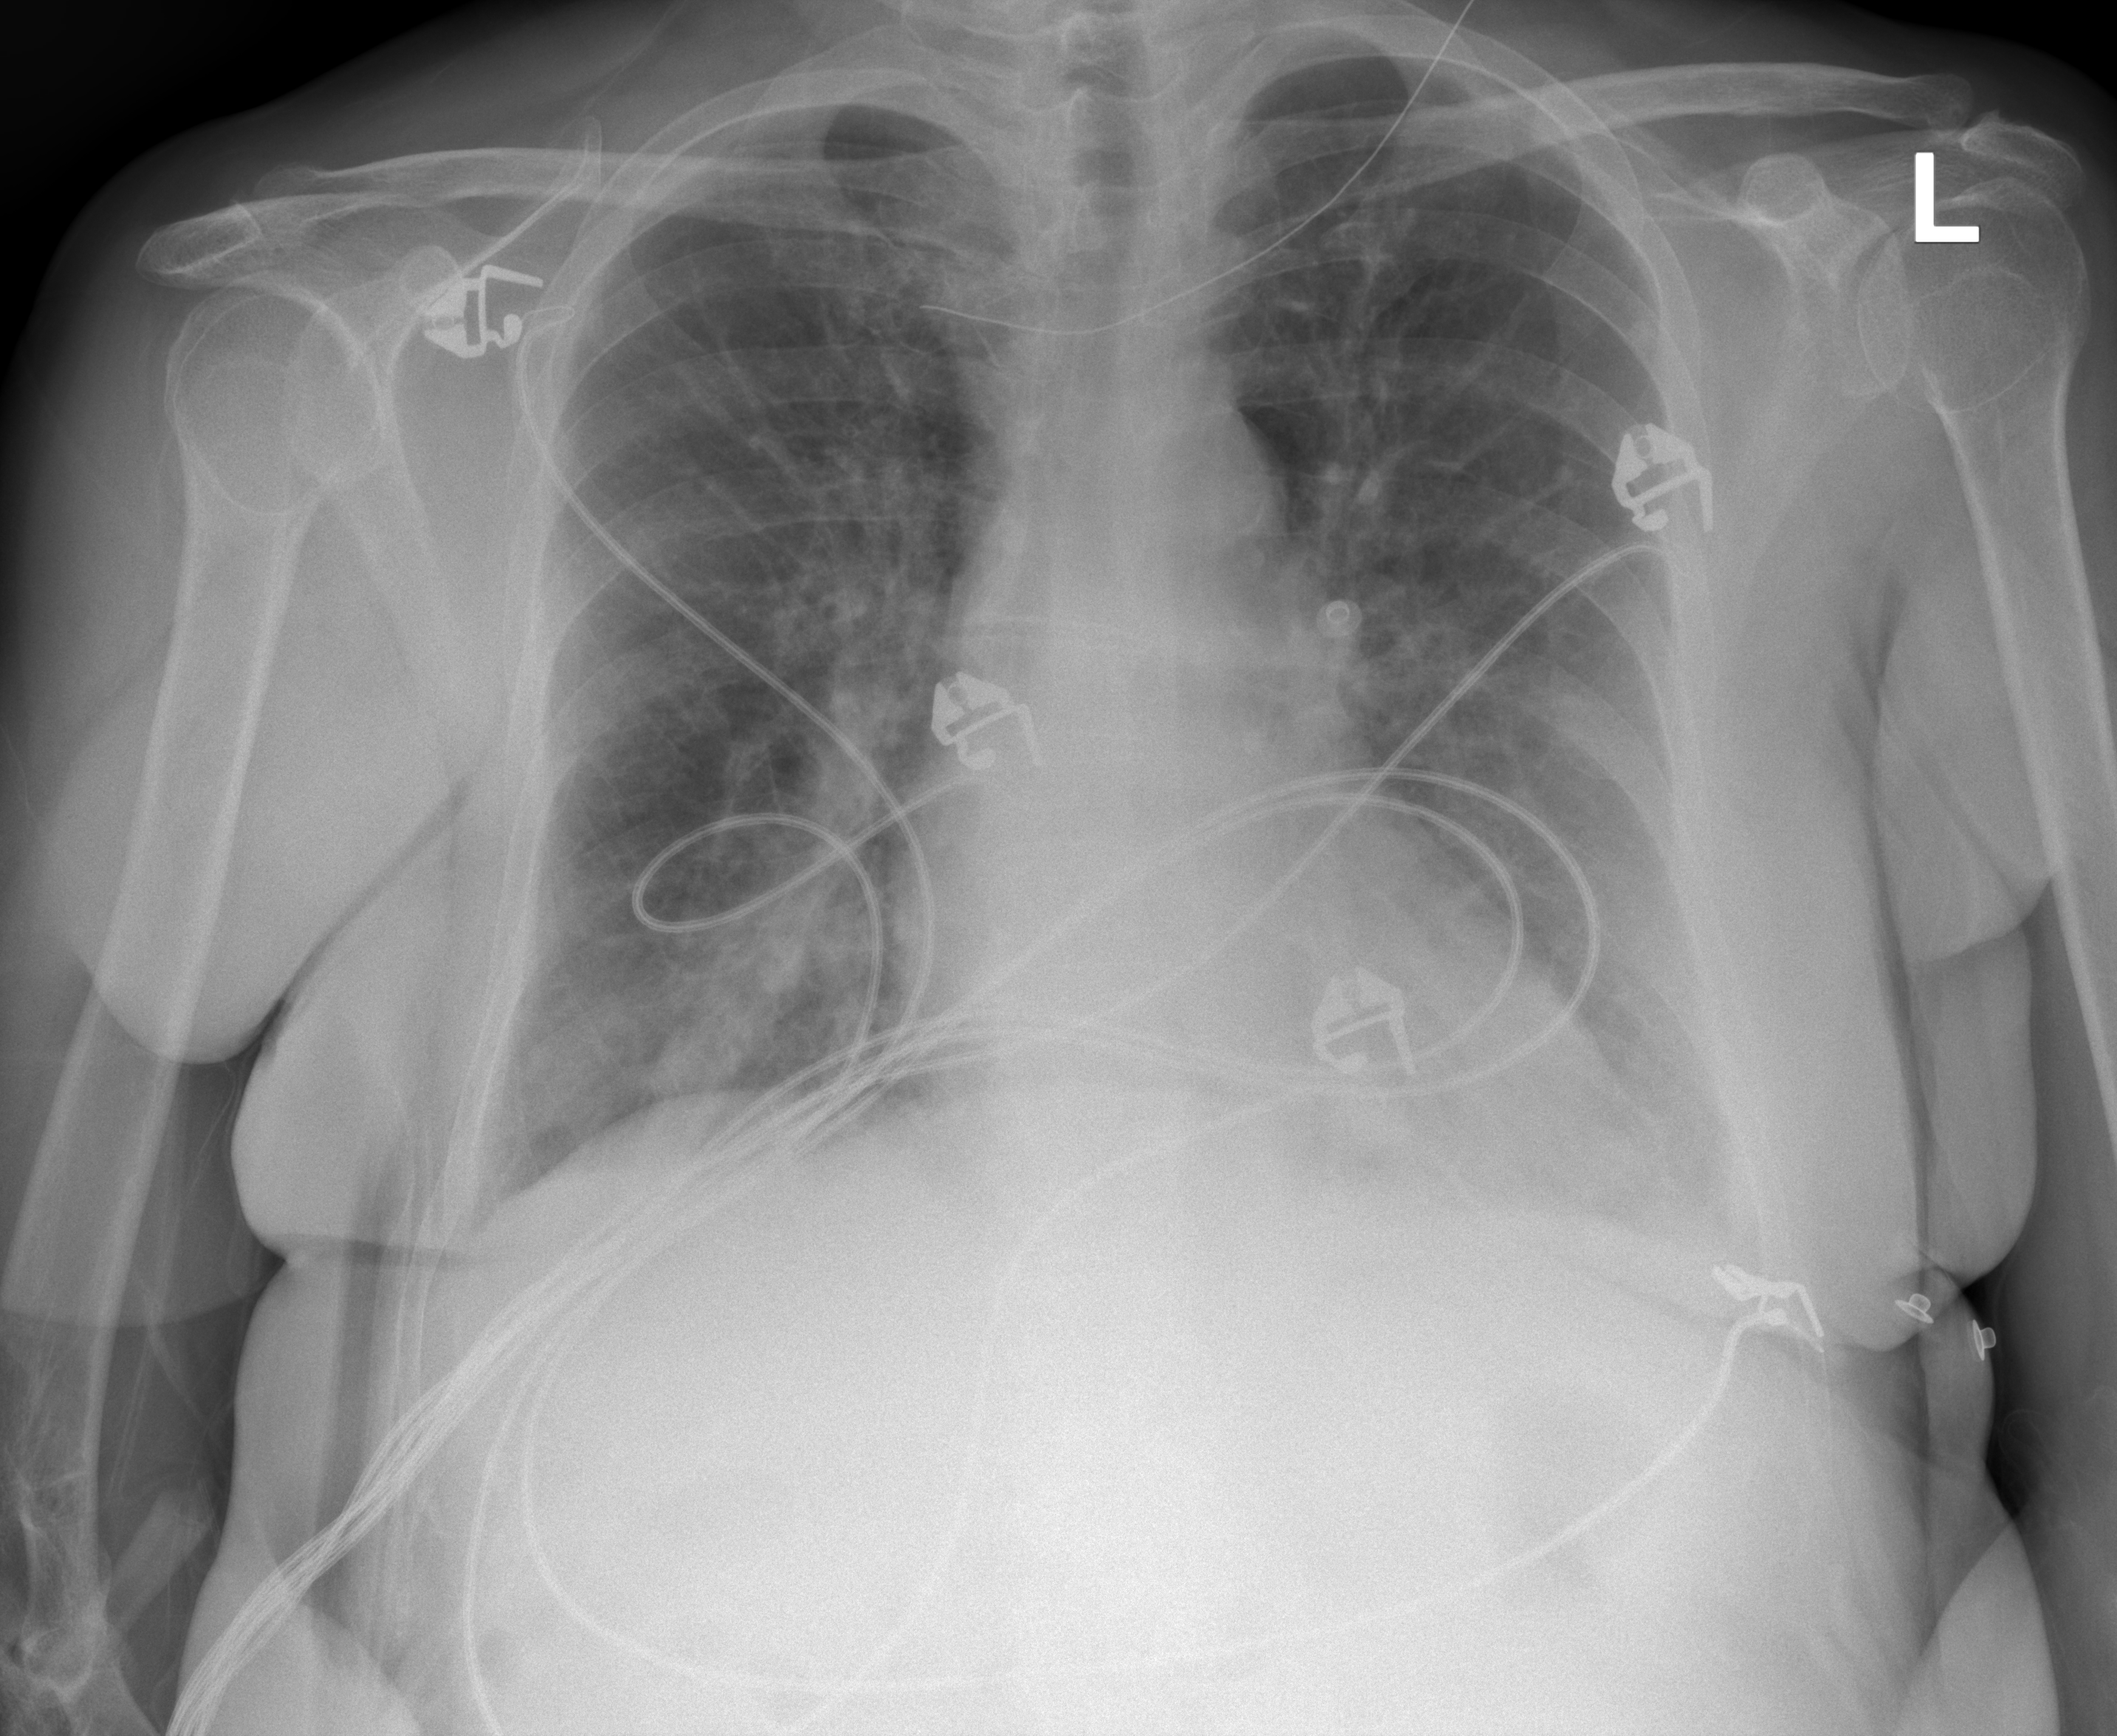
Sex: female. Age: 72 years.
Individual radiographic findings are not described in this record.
Chest radiograph, AP (anteroposterior) view.
The nasopharyngeal swab was positive for SARS-CoV-2.
The examination was classed as showing a radiological finding.